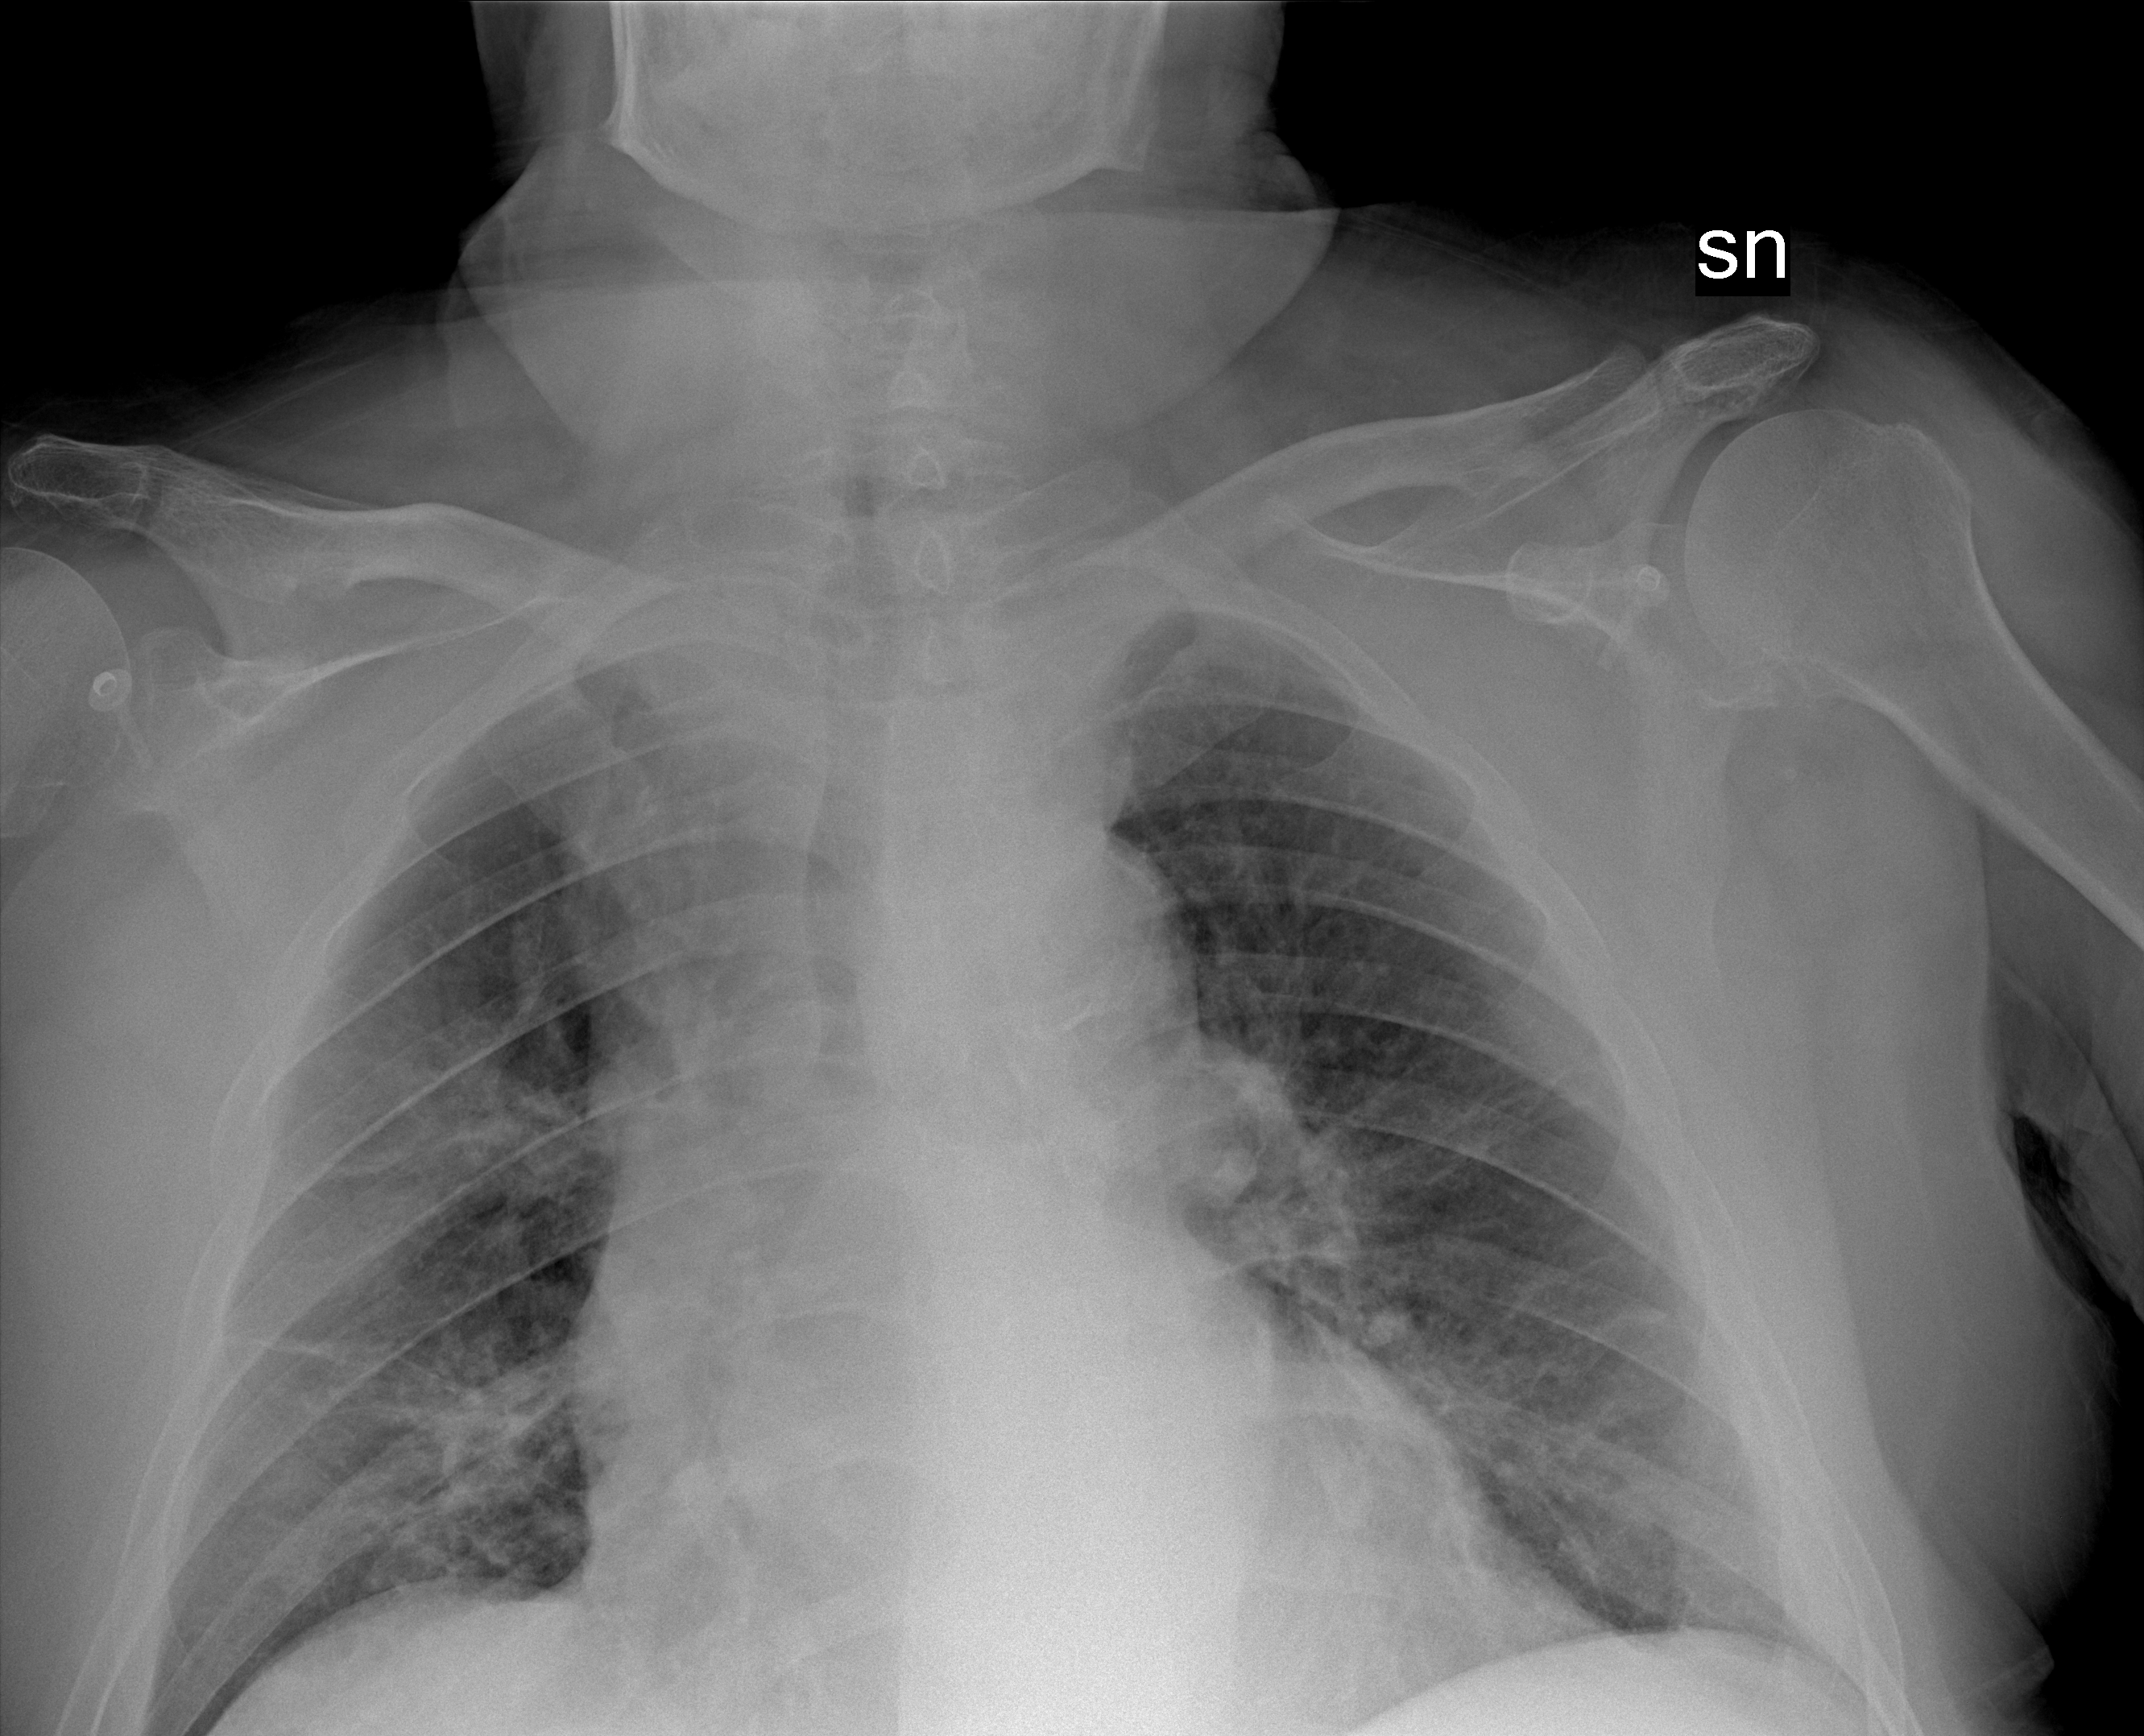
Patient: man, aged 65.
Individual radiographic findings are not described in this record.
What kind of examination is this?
CXR, AP.
The nasopharyngeal swab was positive for SARS-CoV-2.
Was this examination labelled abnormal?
Yes. Radiologists recorded an abnormal finding.